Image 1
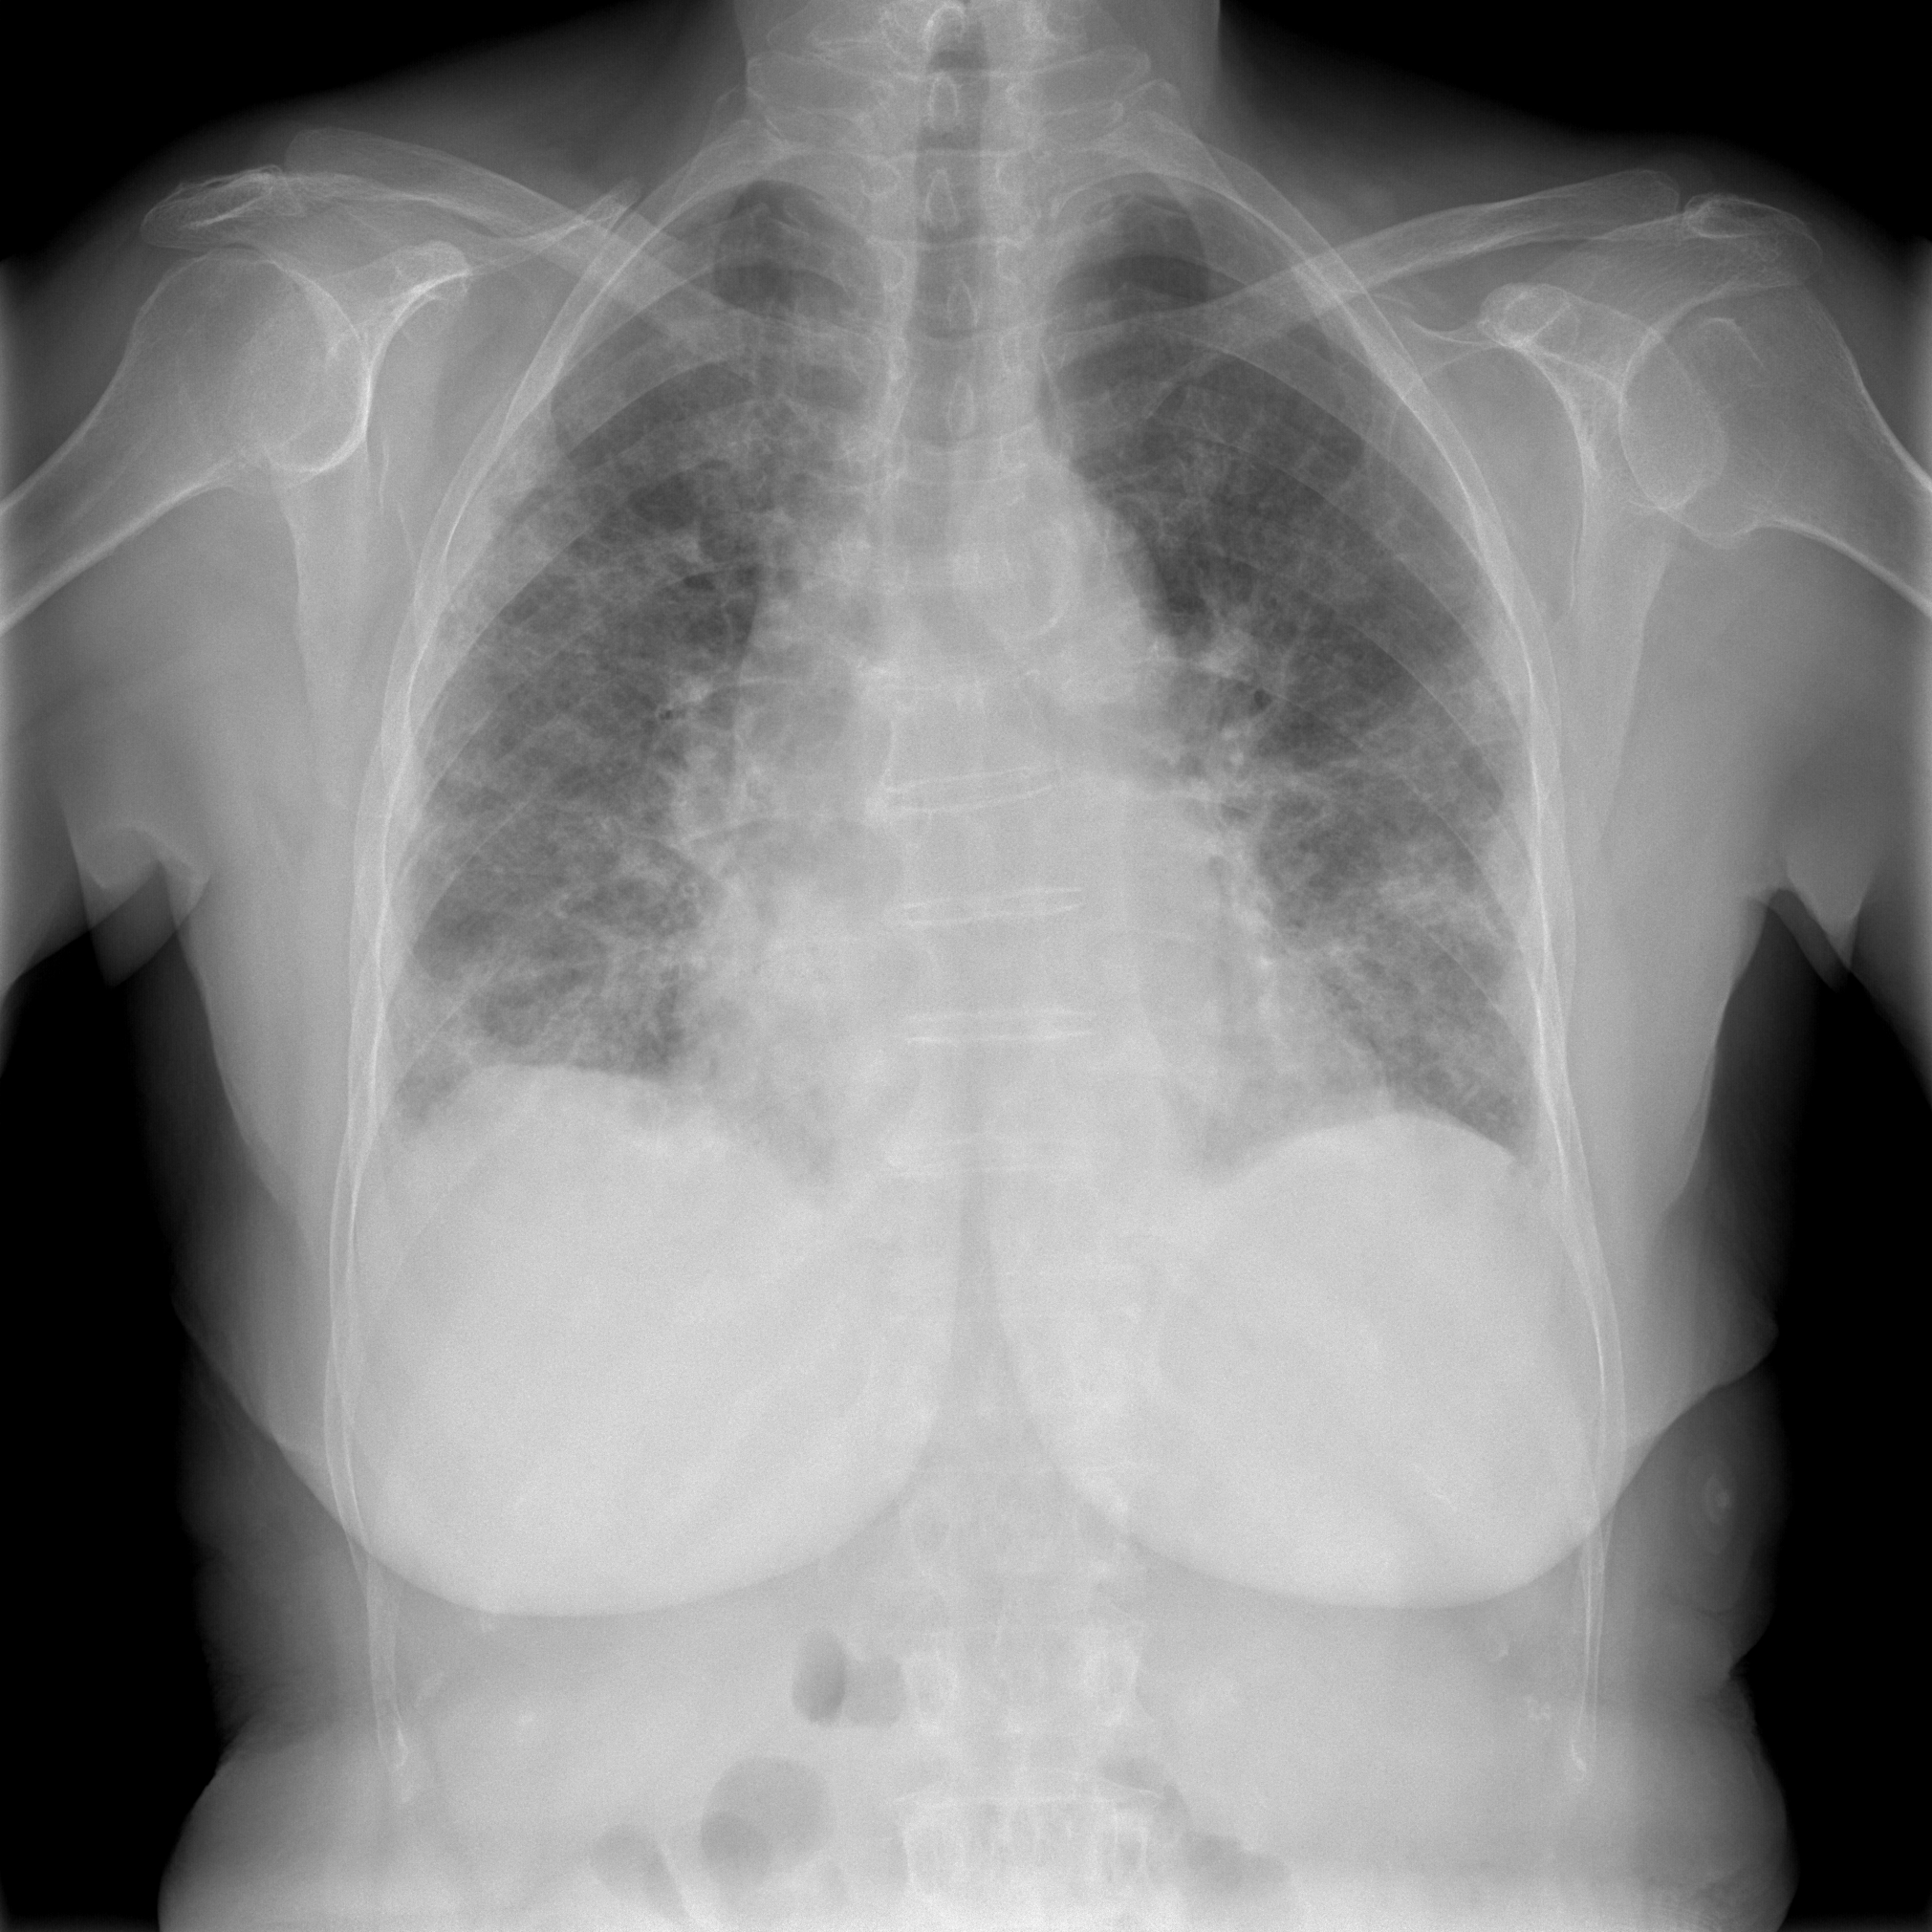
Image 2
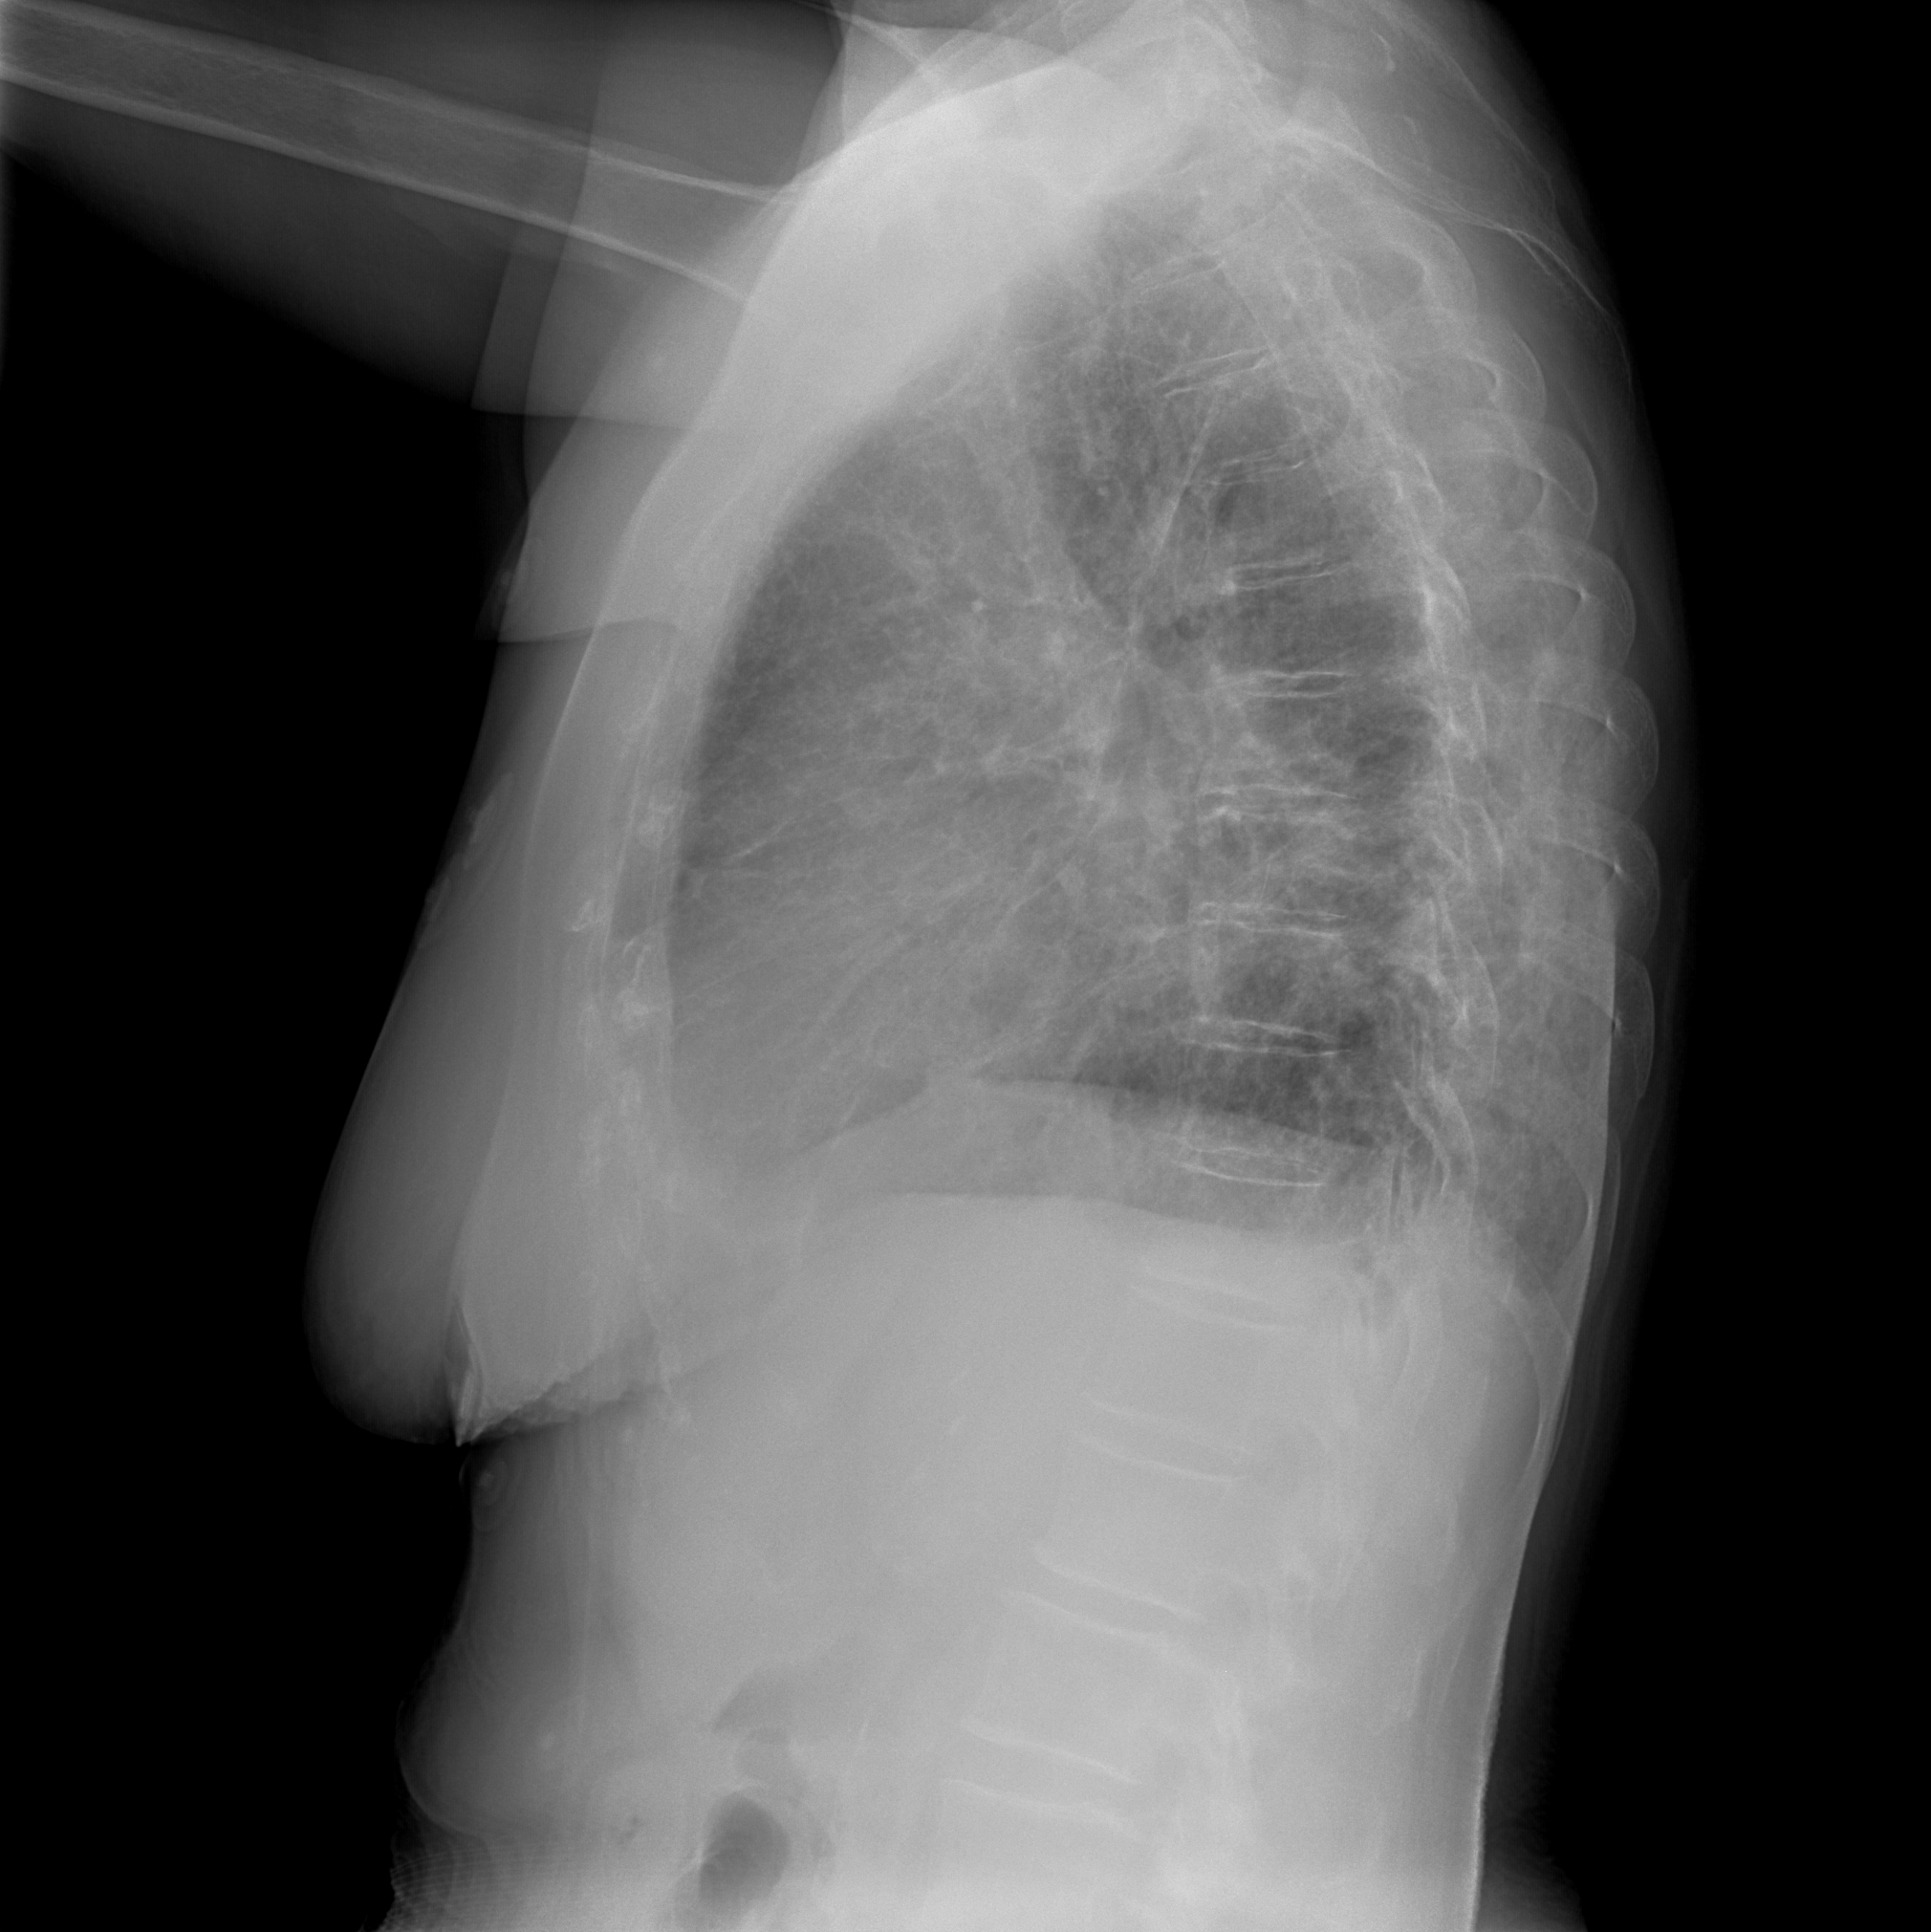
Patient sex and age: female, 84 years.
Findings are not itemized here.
Two chest films of the same patient: PA (Image 1), lateral (Image 2).
LABORATORY (SARS-CoV-2, nasopharyngeal swab):
Positive.
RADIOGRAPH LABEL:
Abnormal (finding recorded).